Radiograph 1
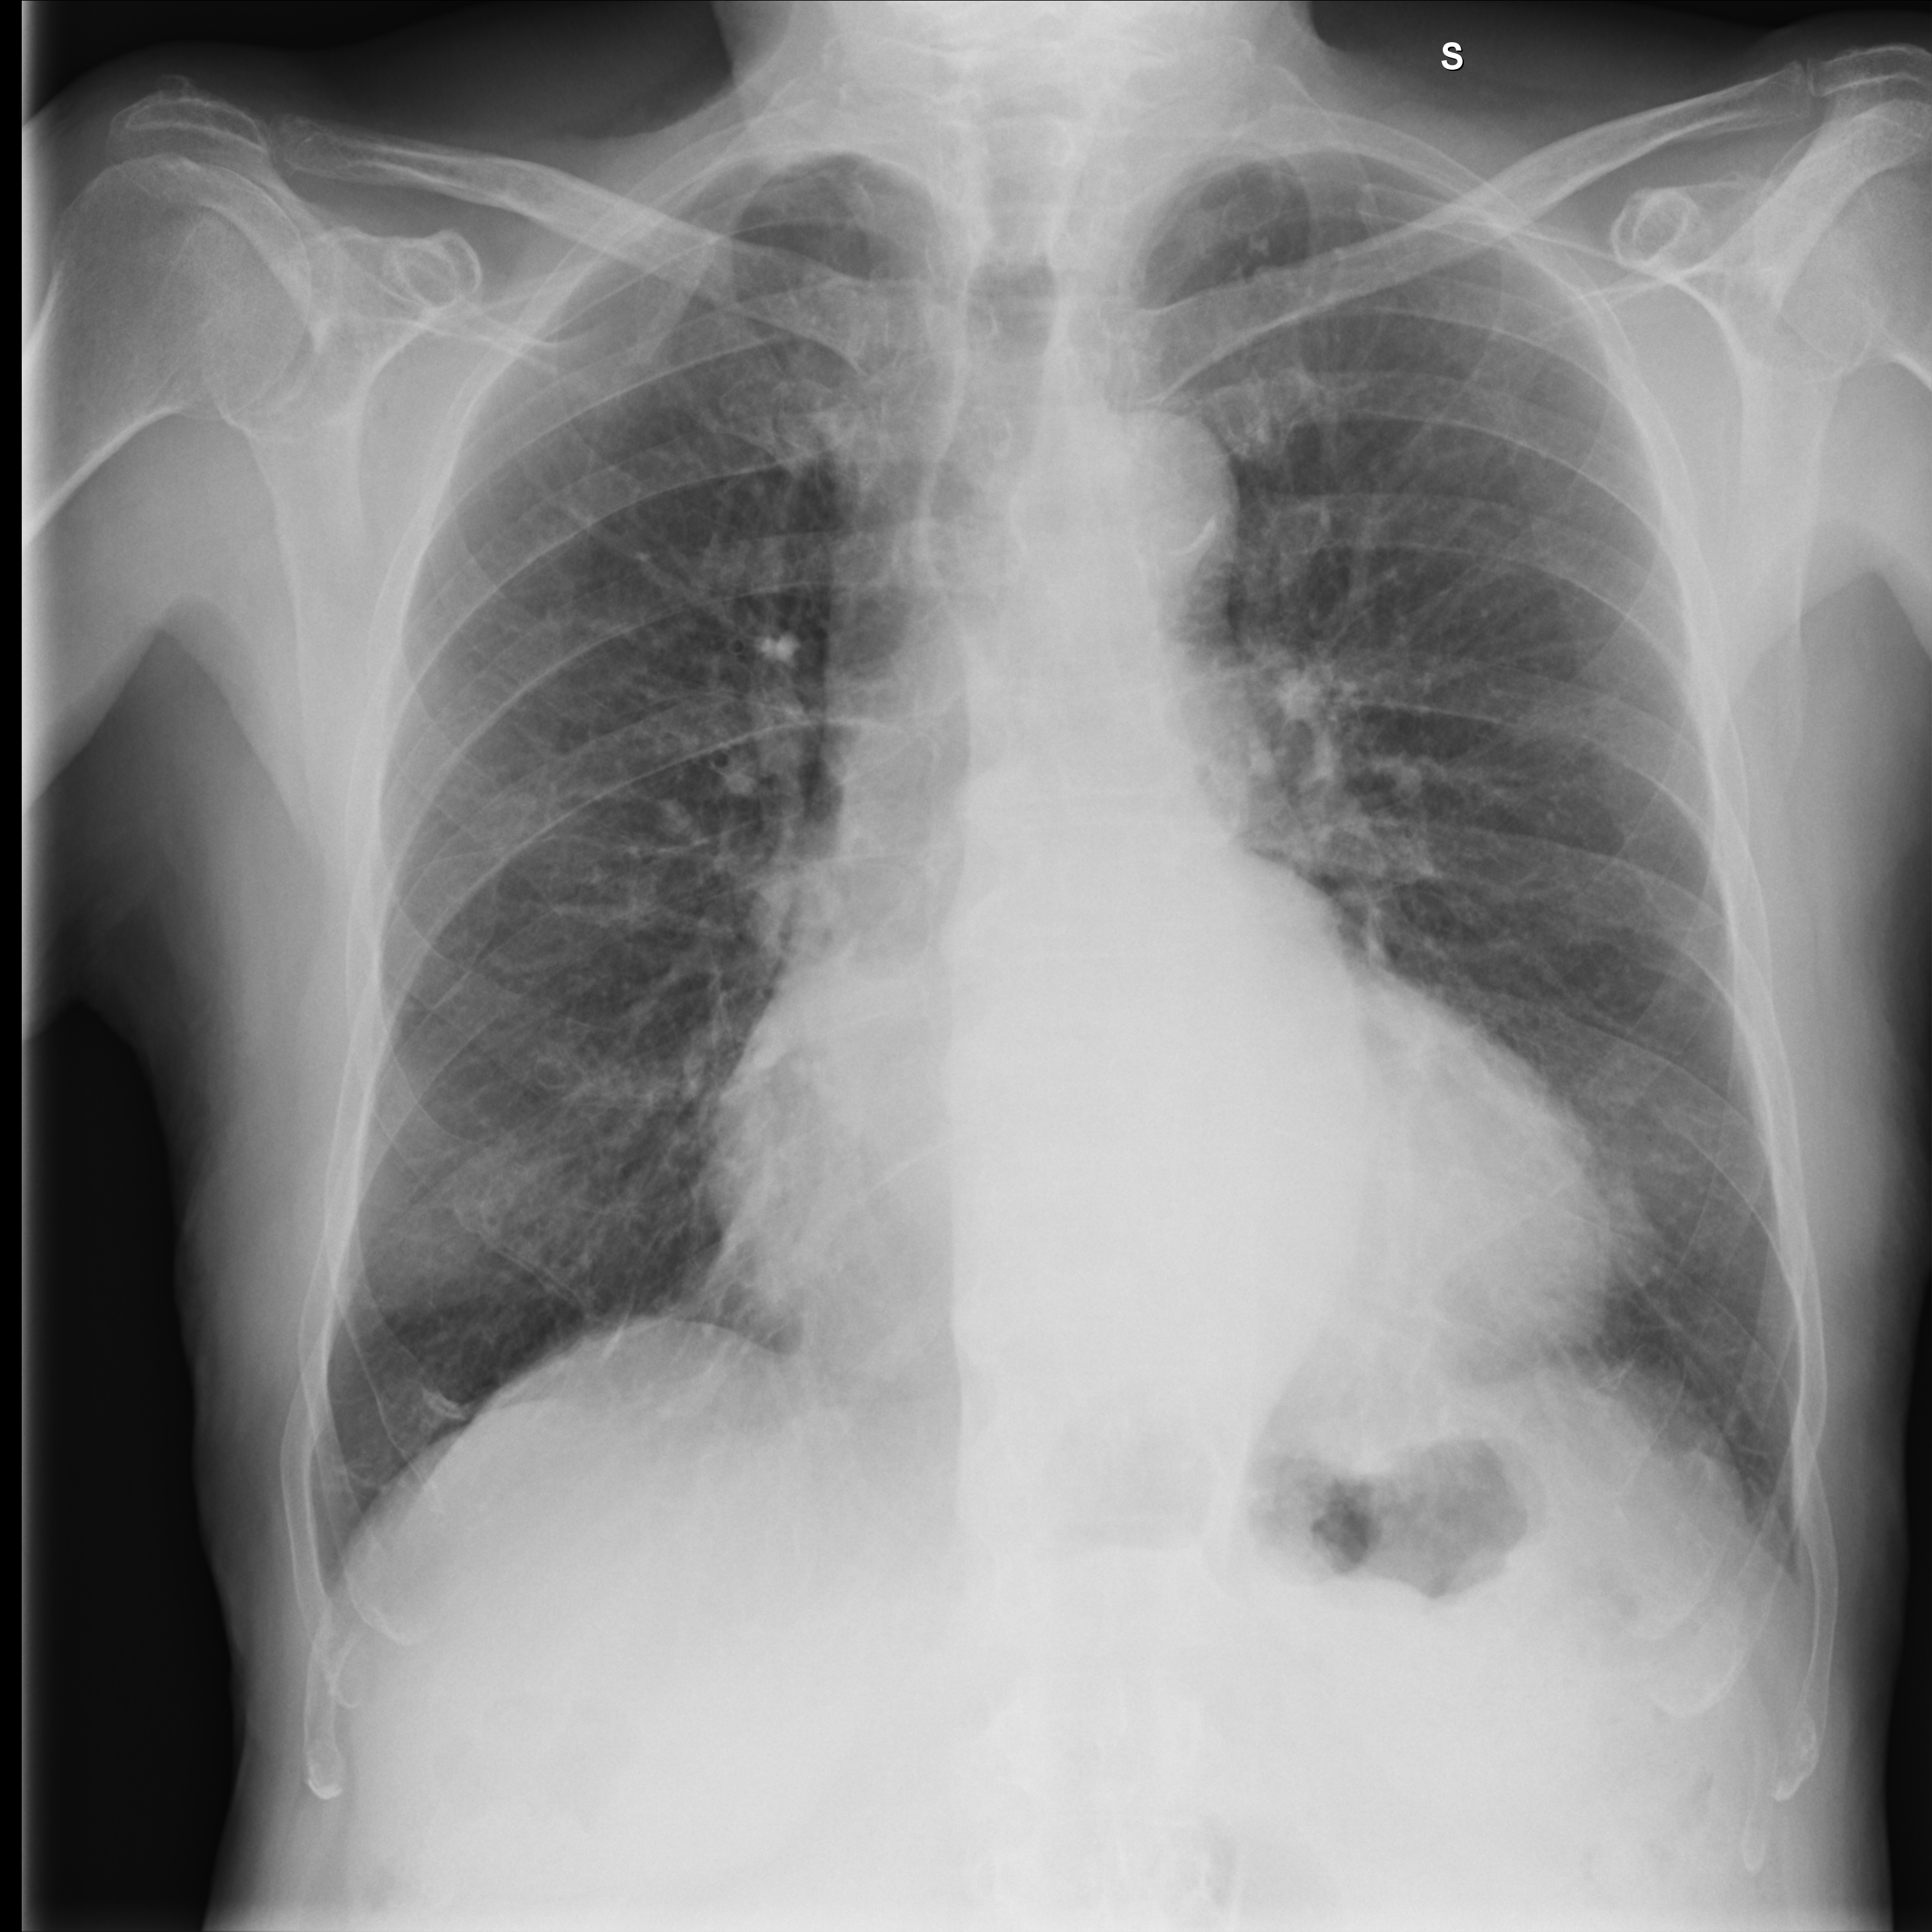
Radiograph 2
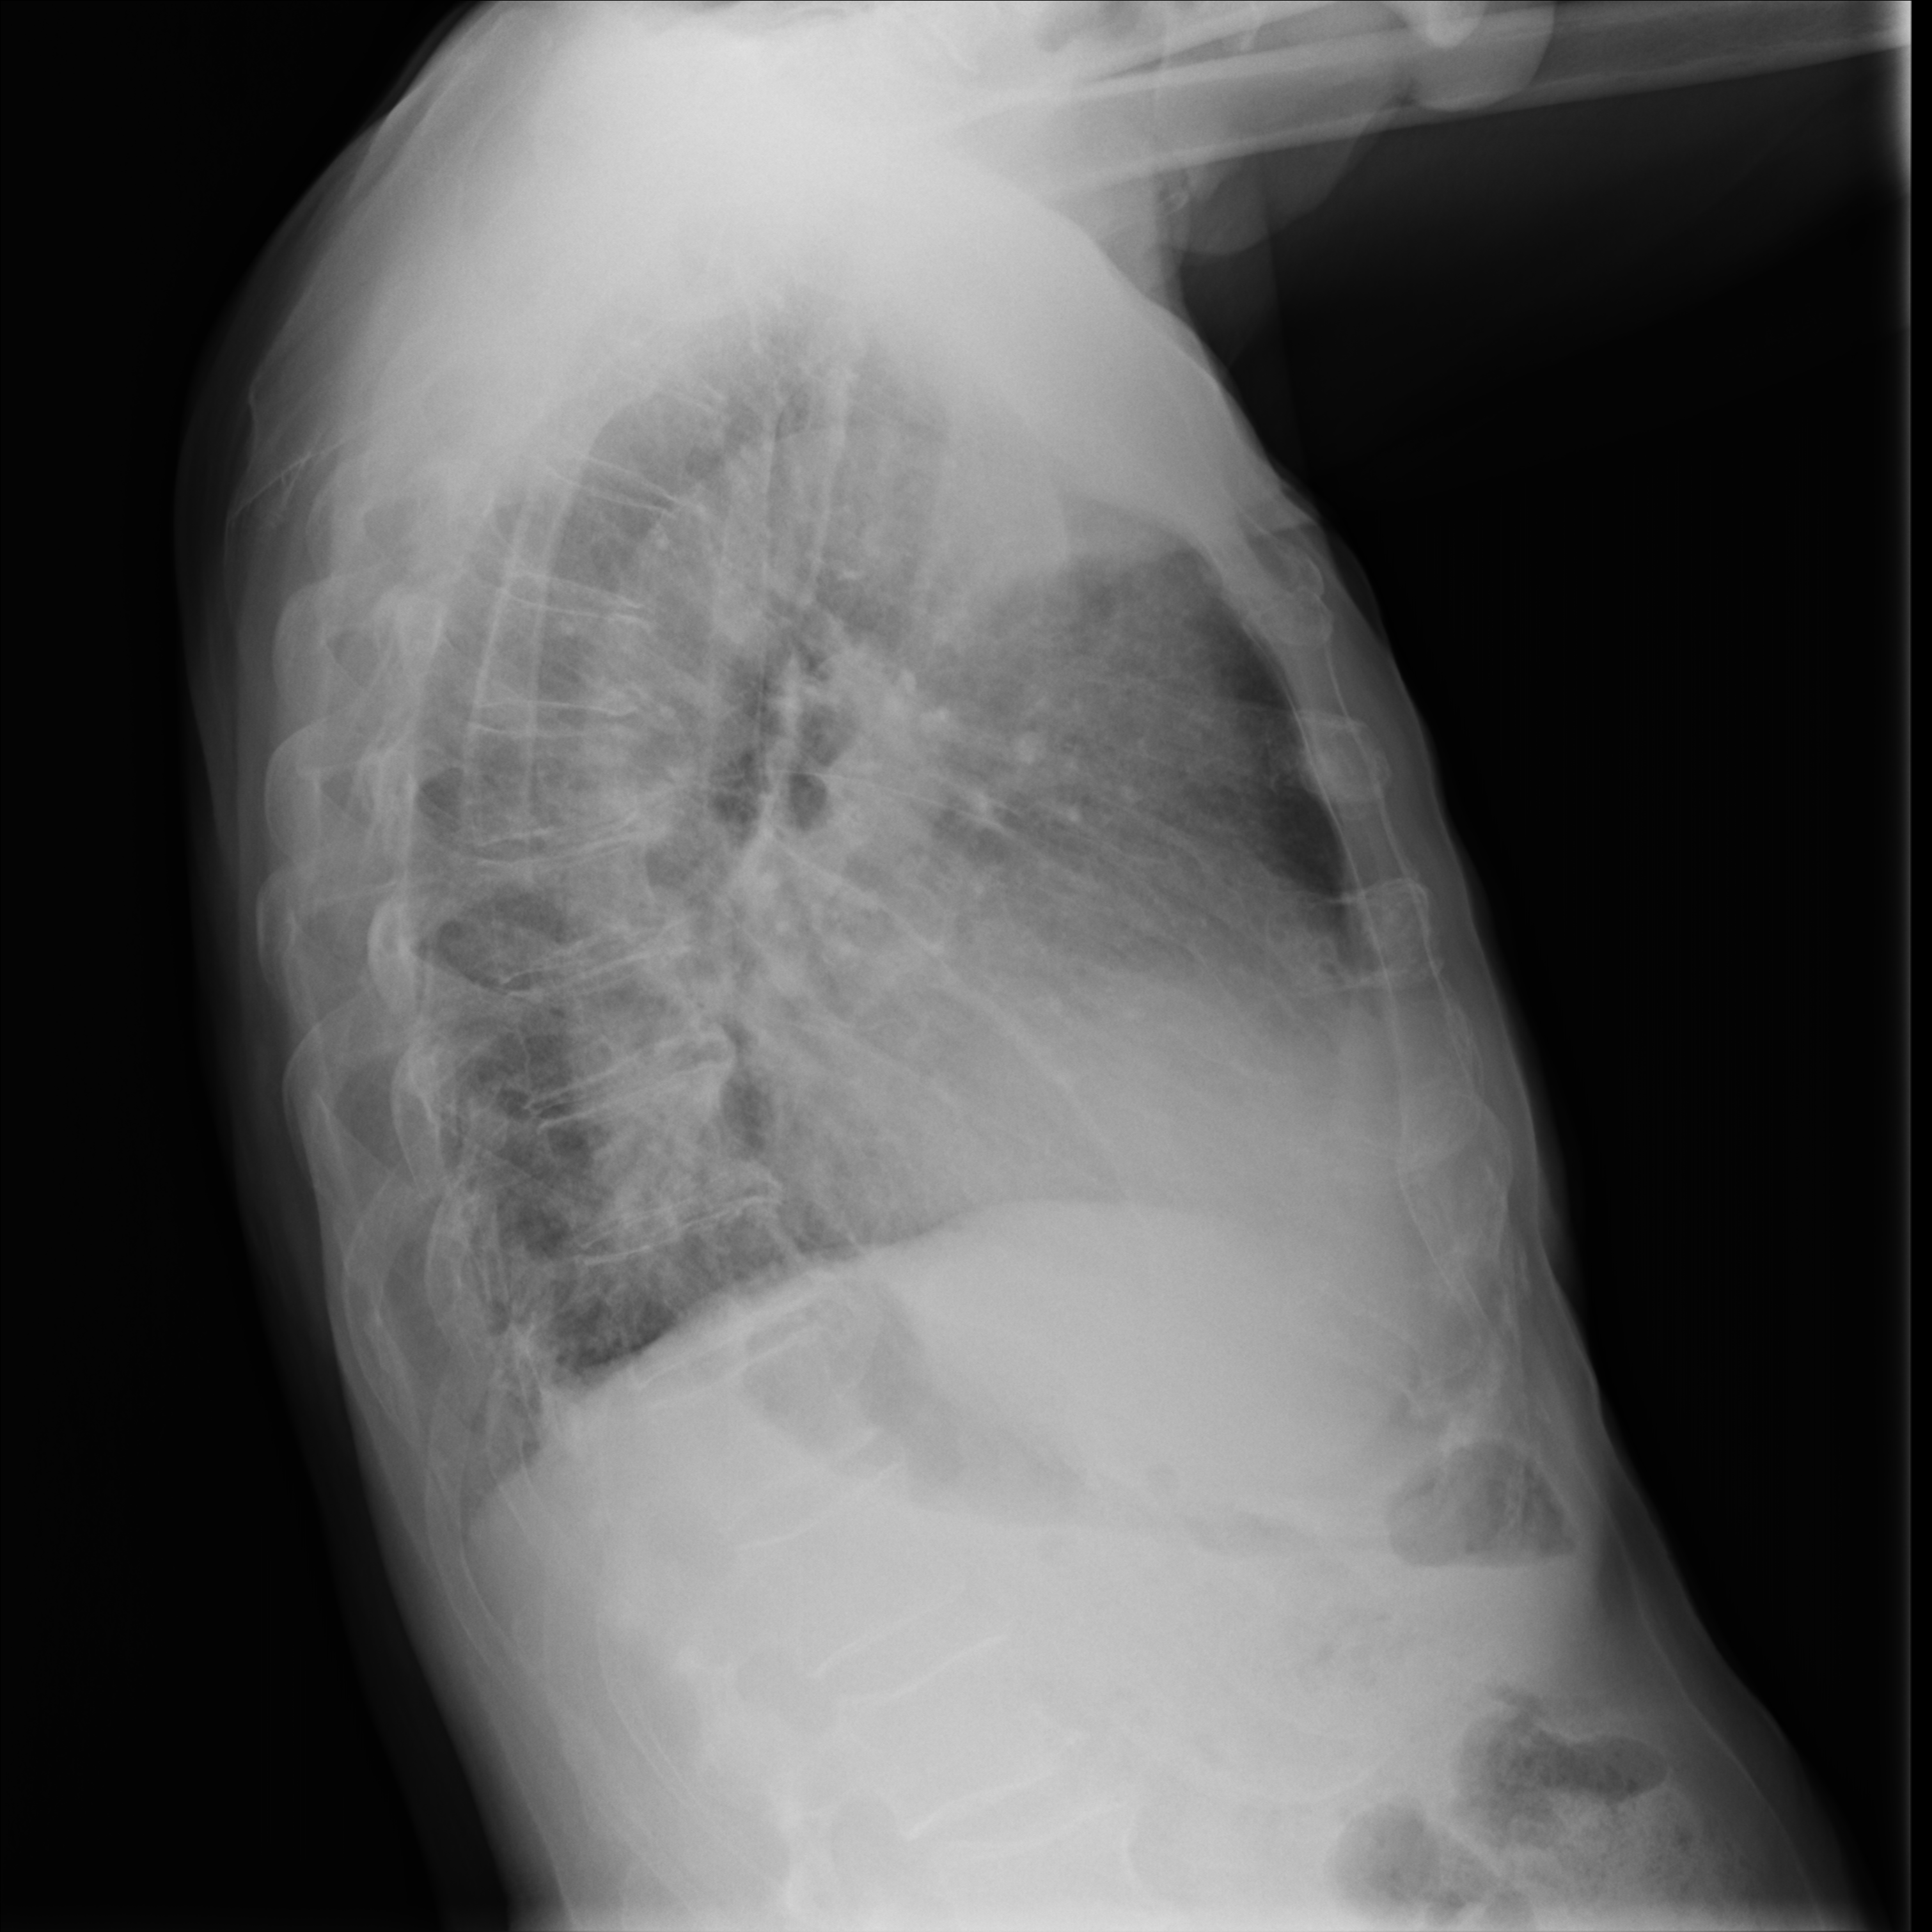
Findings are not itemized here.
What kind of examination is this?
Chest radiographs from one examination: PA (Radiograph 1), lateral (Radiograph 2).
The nasopharyngeal swab was negative for SARS-CoV-2.
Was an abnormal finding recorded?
Yes. The examination was classed as showing a radiological finding.